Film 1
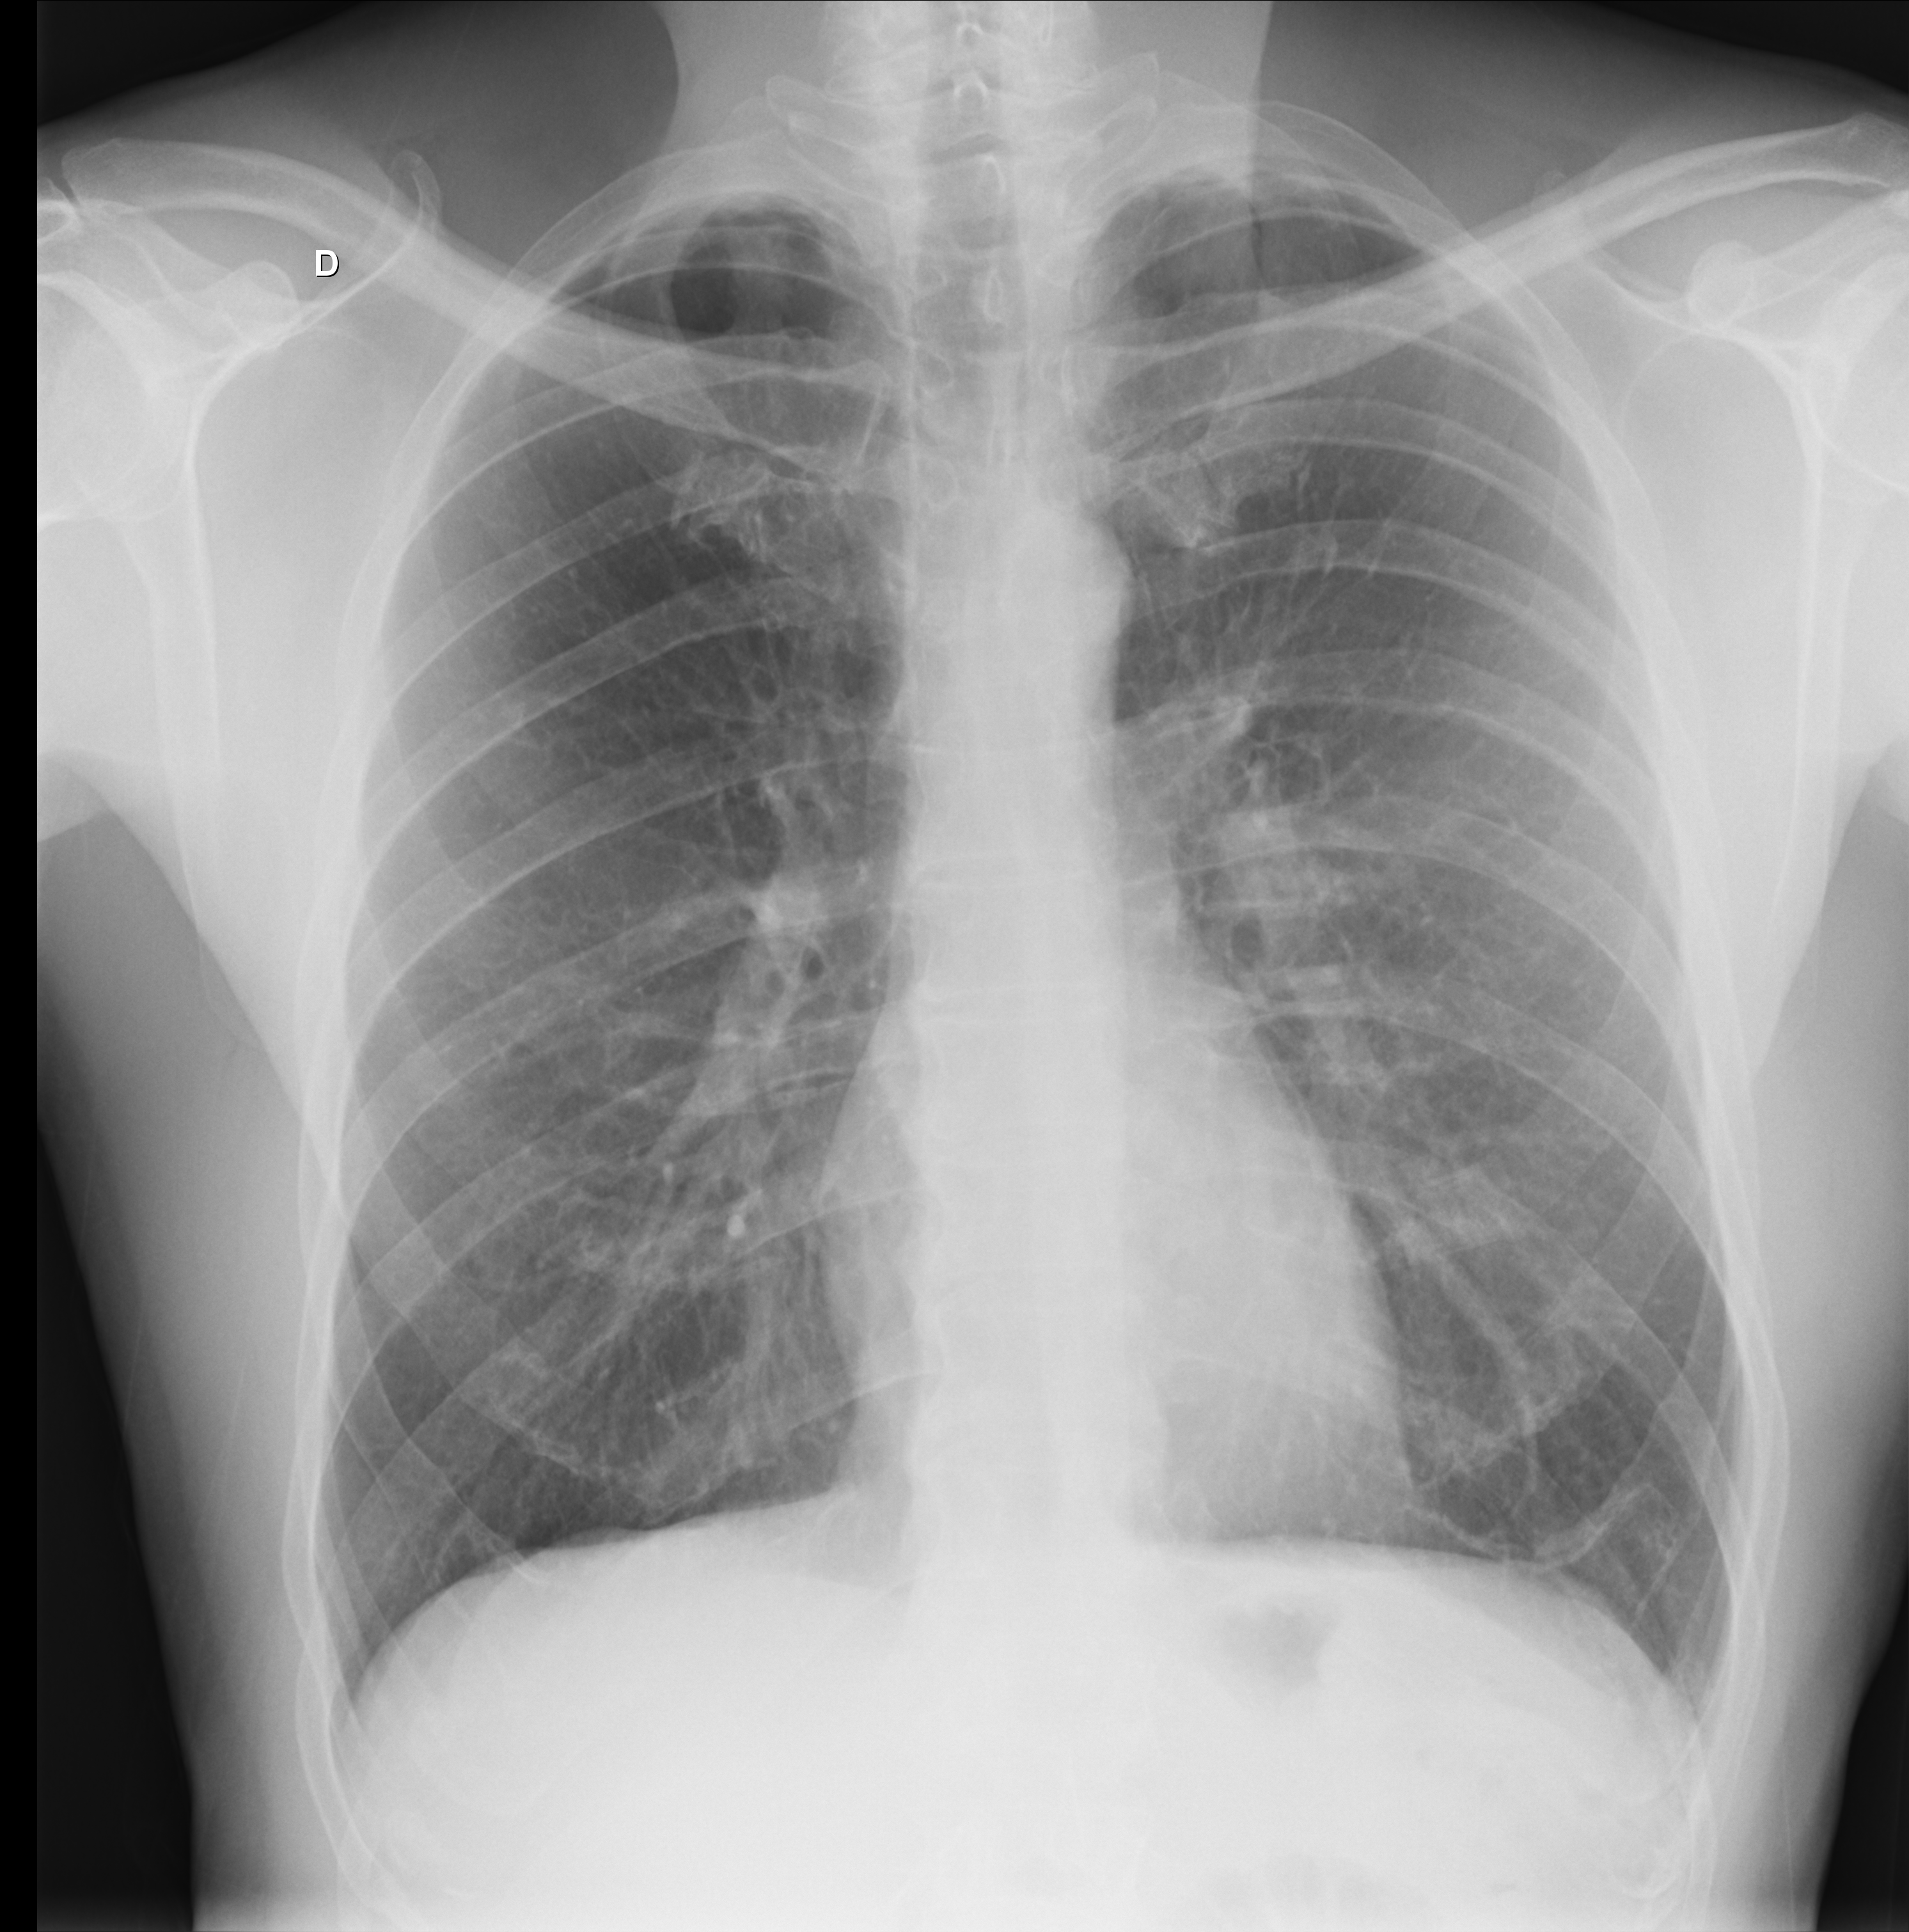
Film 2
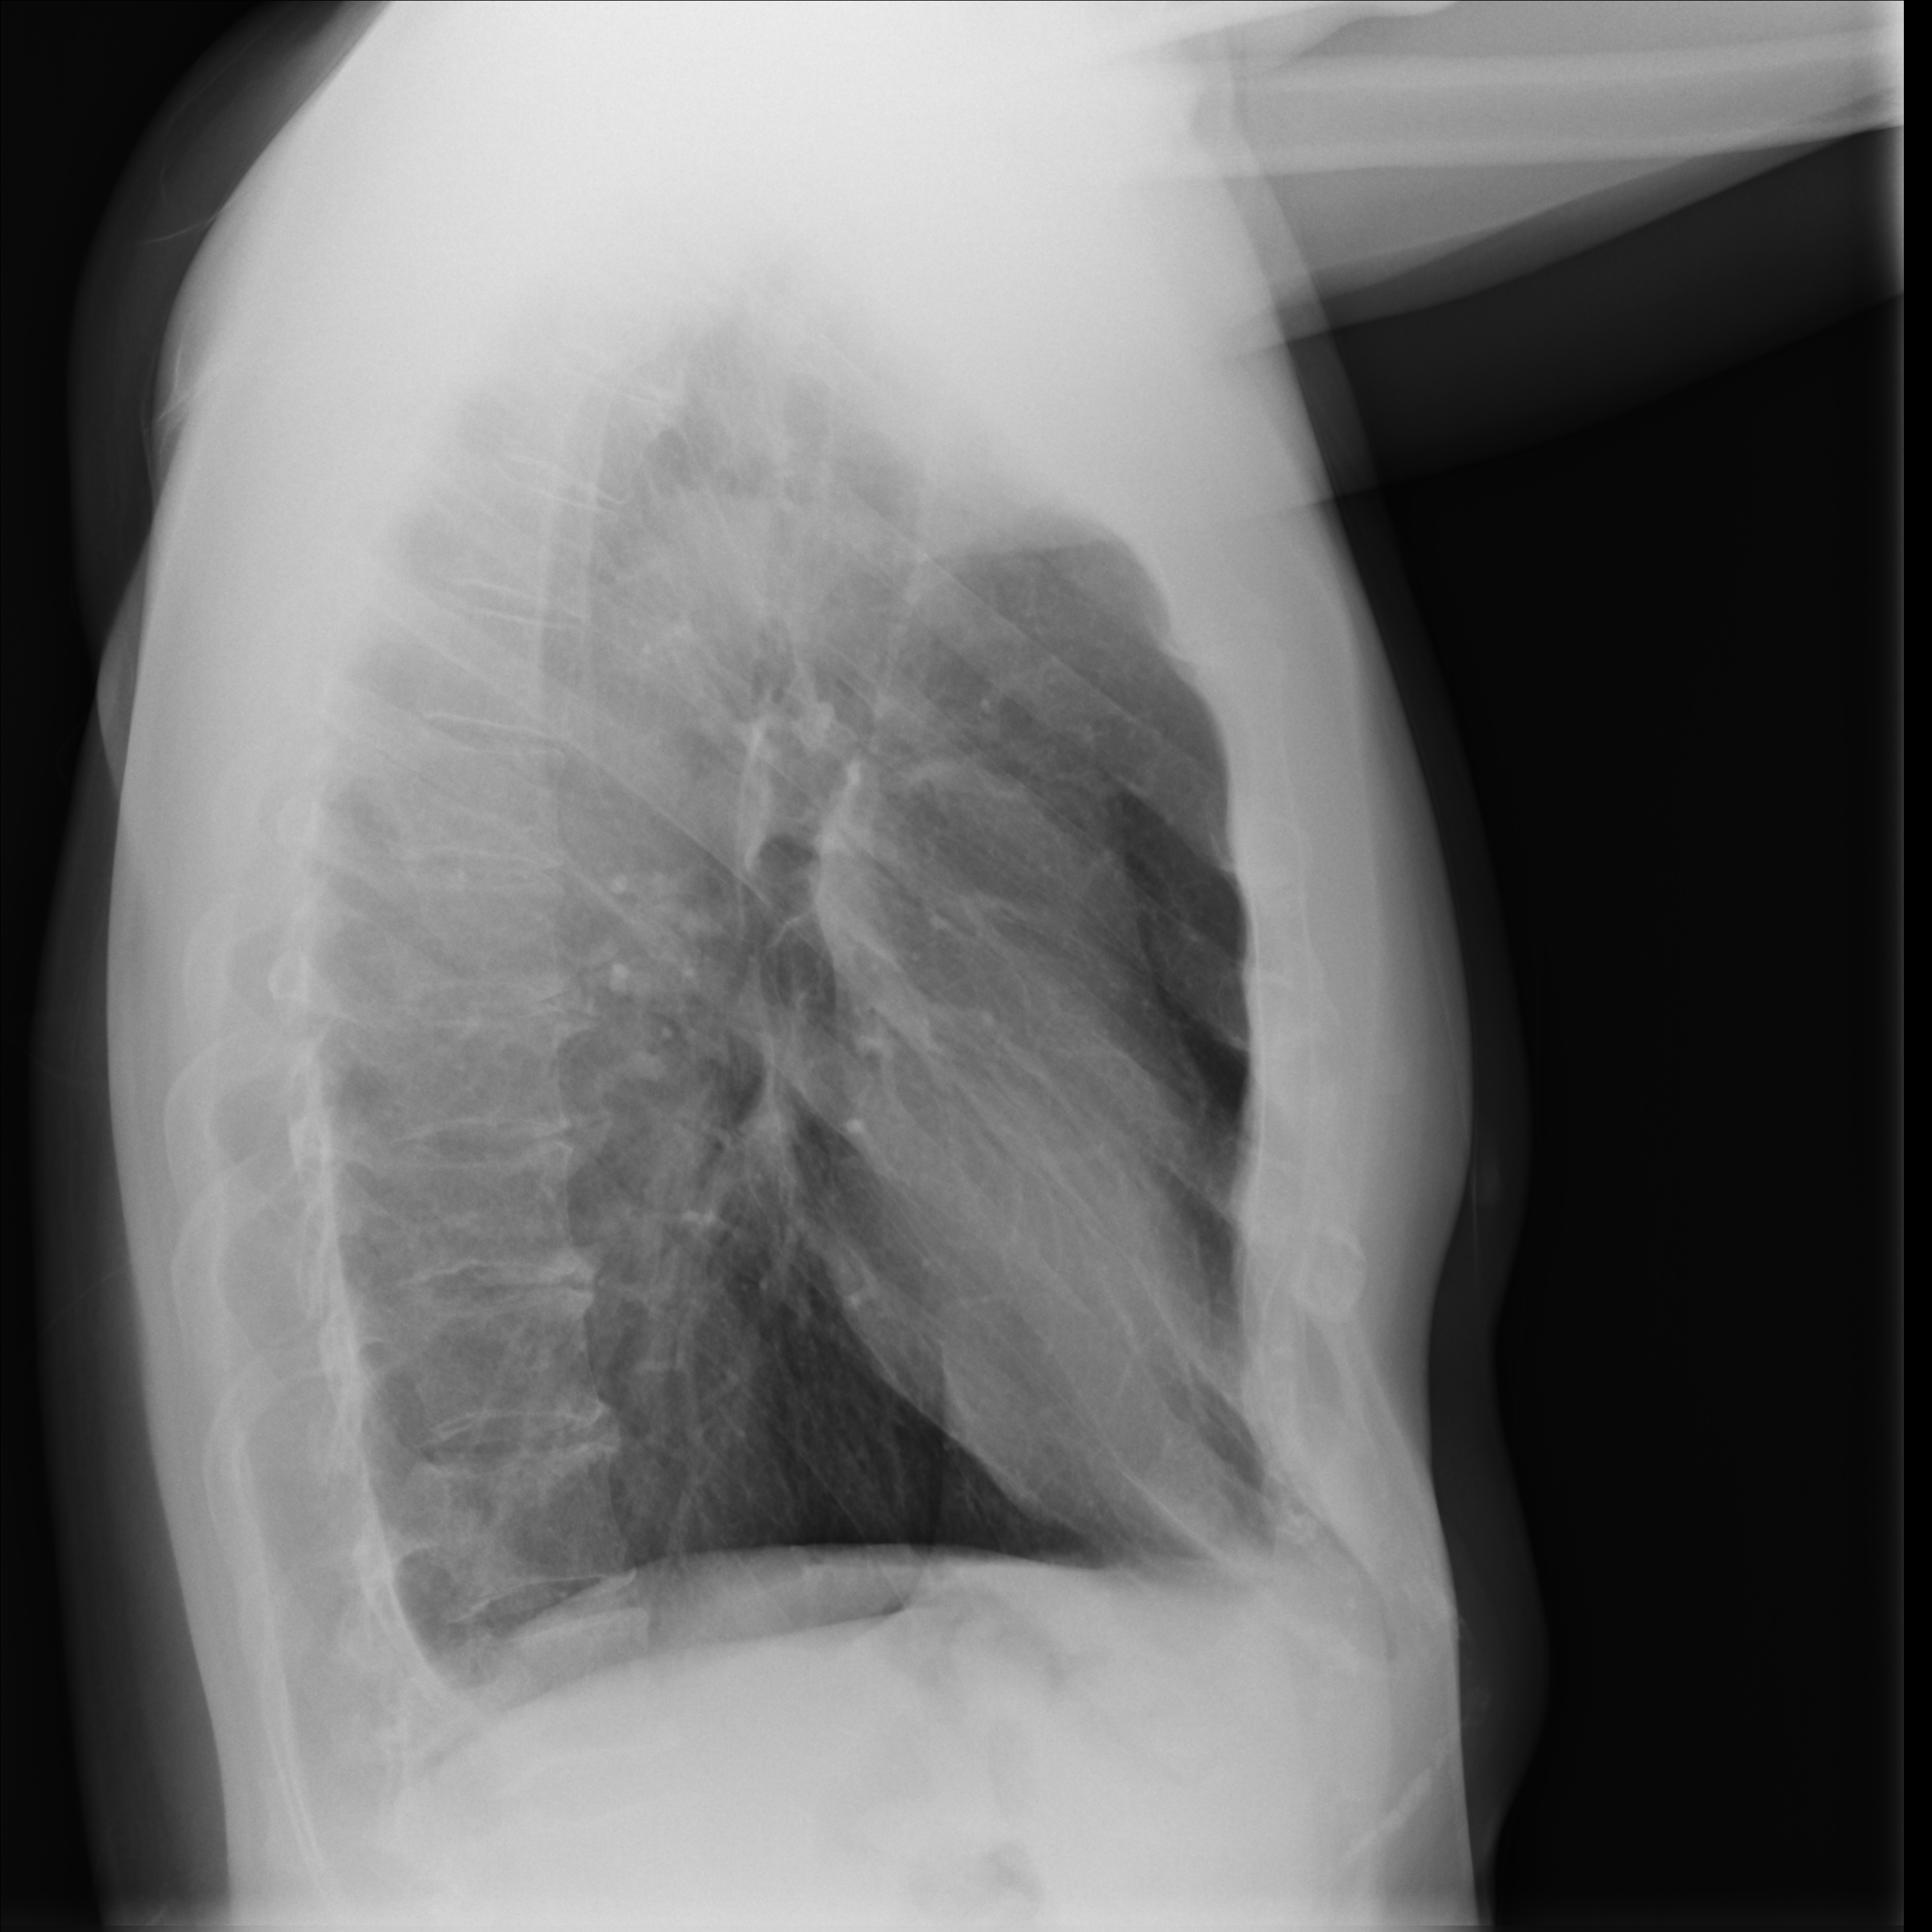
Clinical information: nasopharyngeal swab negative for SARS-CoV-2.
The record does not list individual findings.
Examination: chest radiography. Views: PA (Film 1), lateral (Film 2).
The examination was classed as showing a radiological finding.